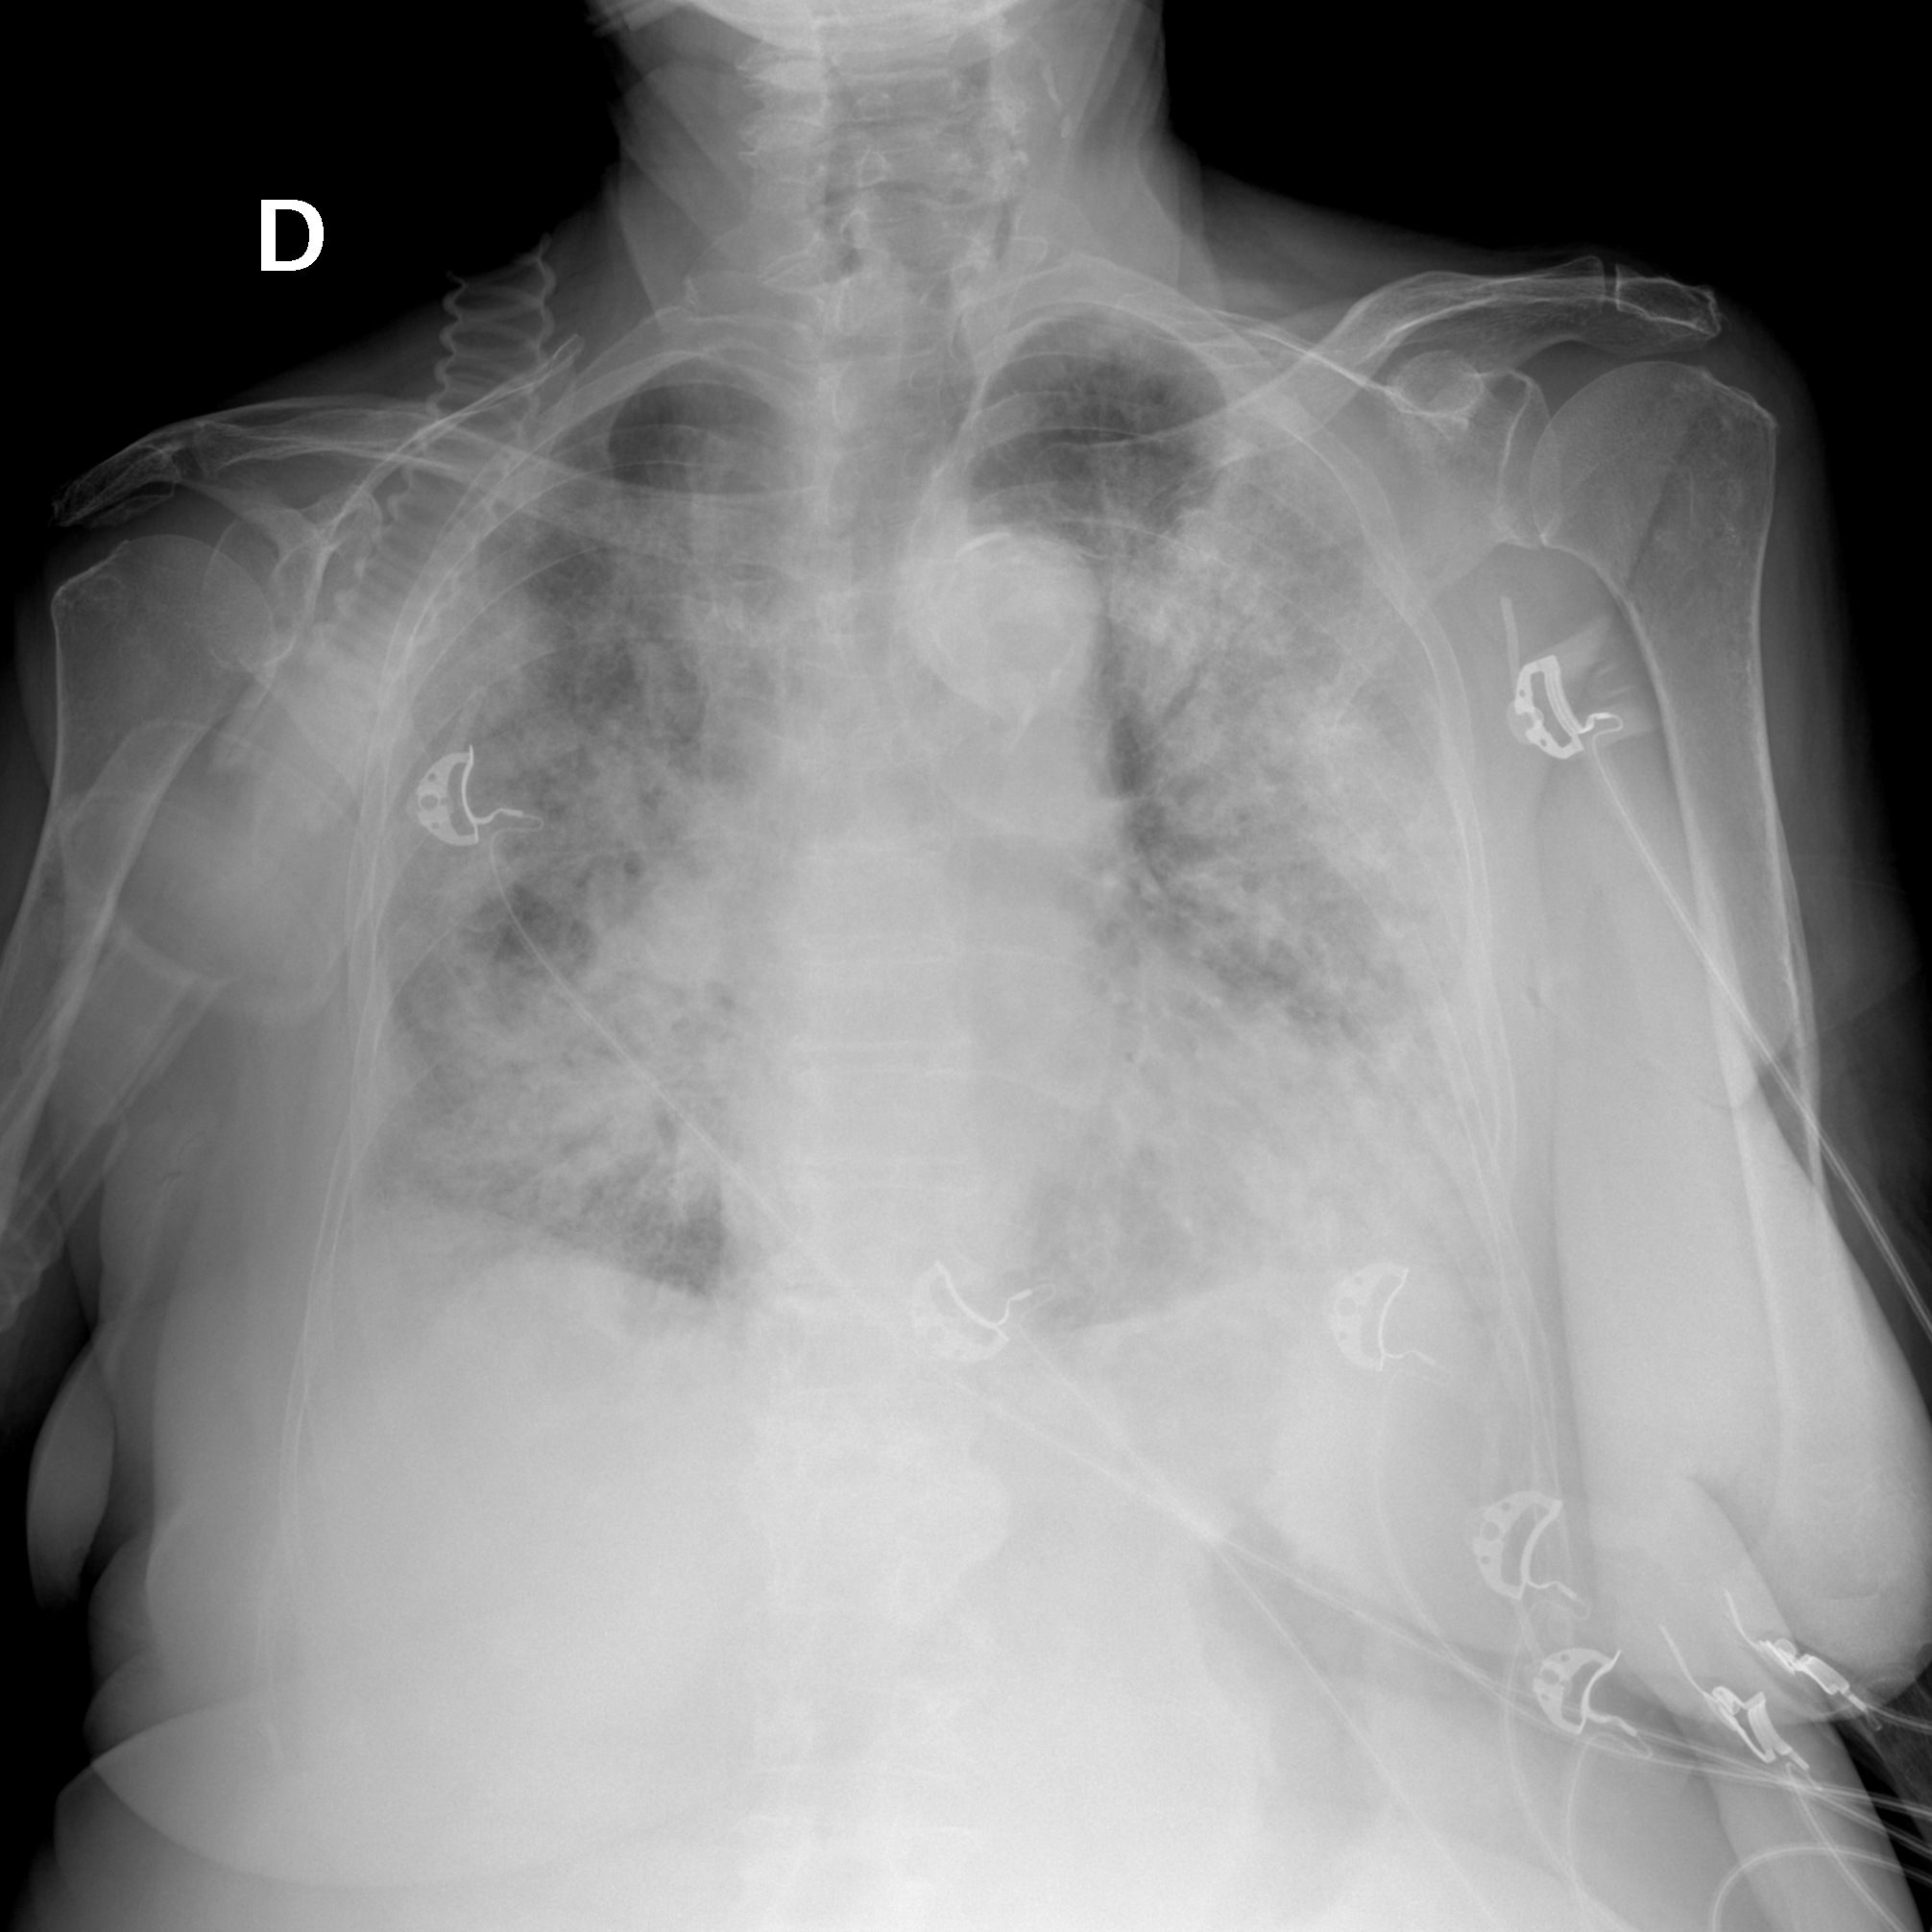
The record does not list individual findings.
Chest X-ray, AP (anteroposterior) projection.
COVID-19 swab result:
Positive.